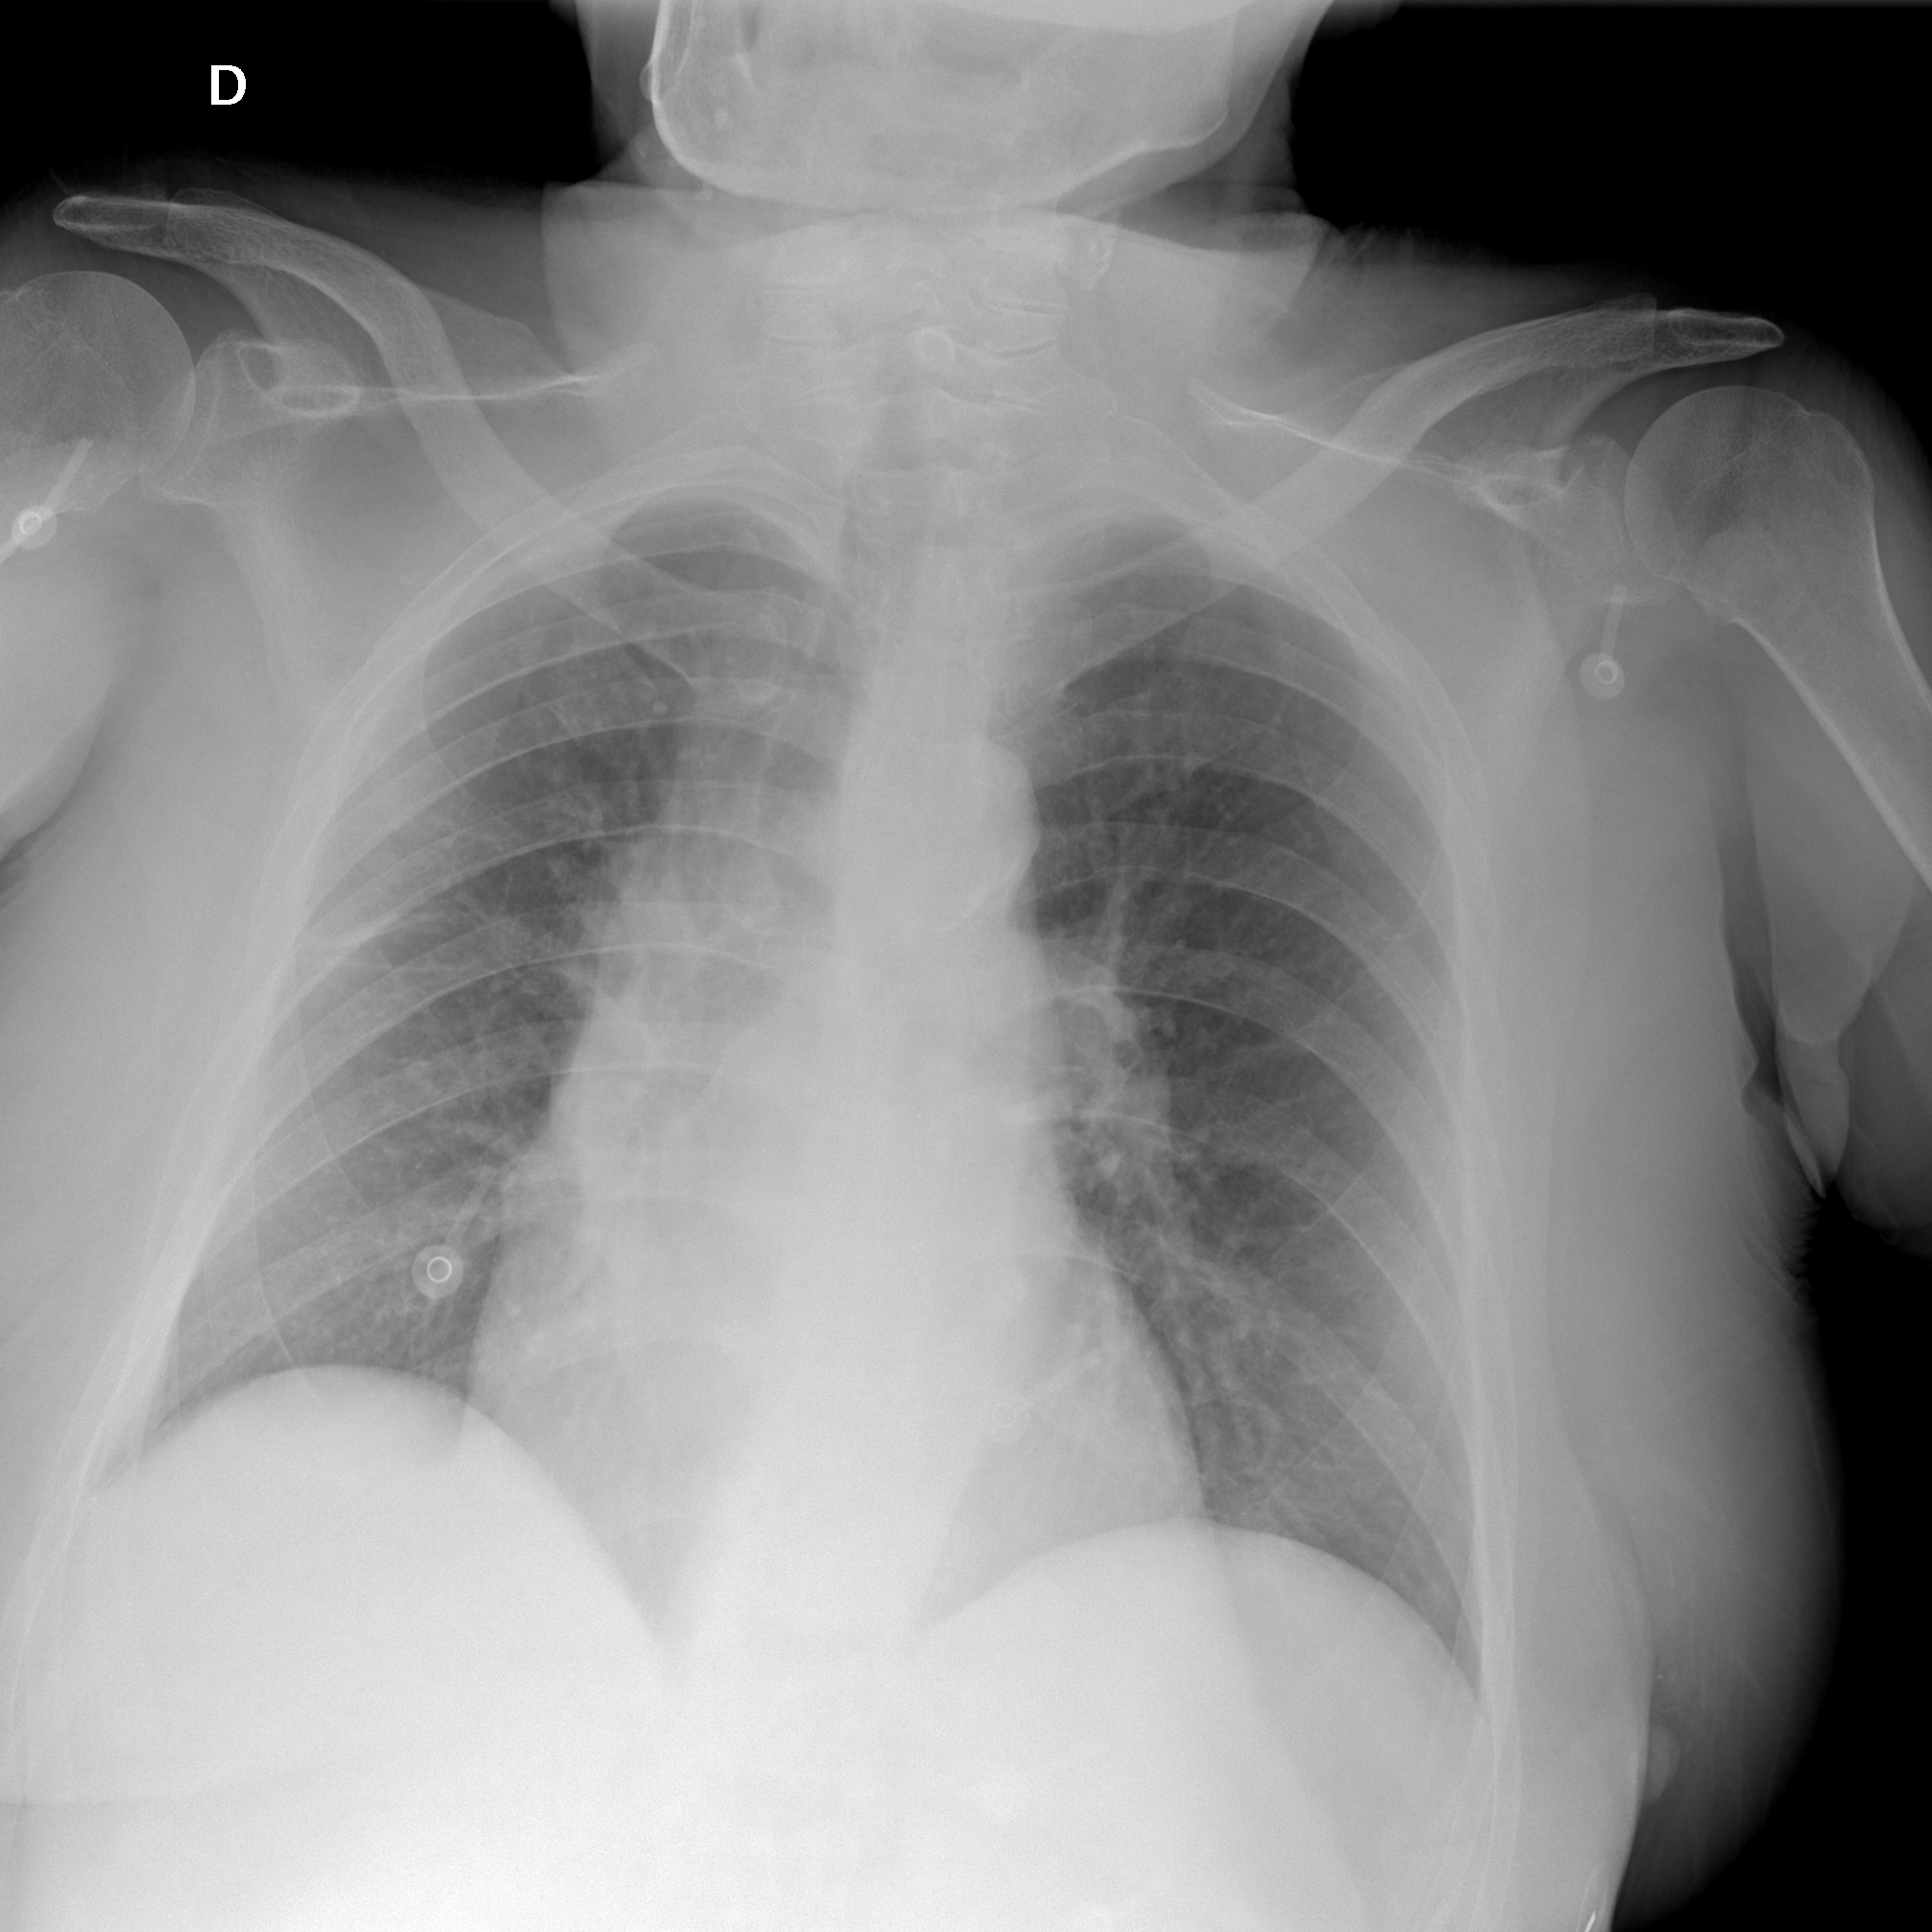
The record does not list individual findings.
This is a chest radiograph in the anteroposterior (AP) projection.
The nasopharyngeal swab was negative for SARS-CoV-2.
The examination was classed as showing no apparent lung pathology.